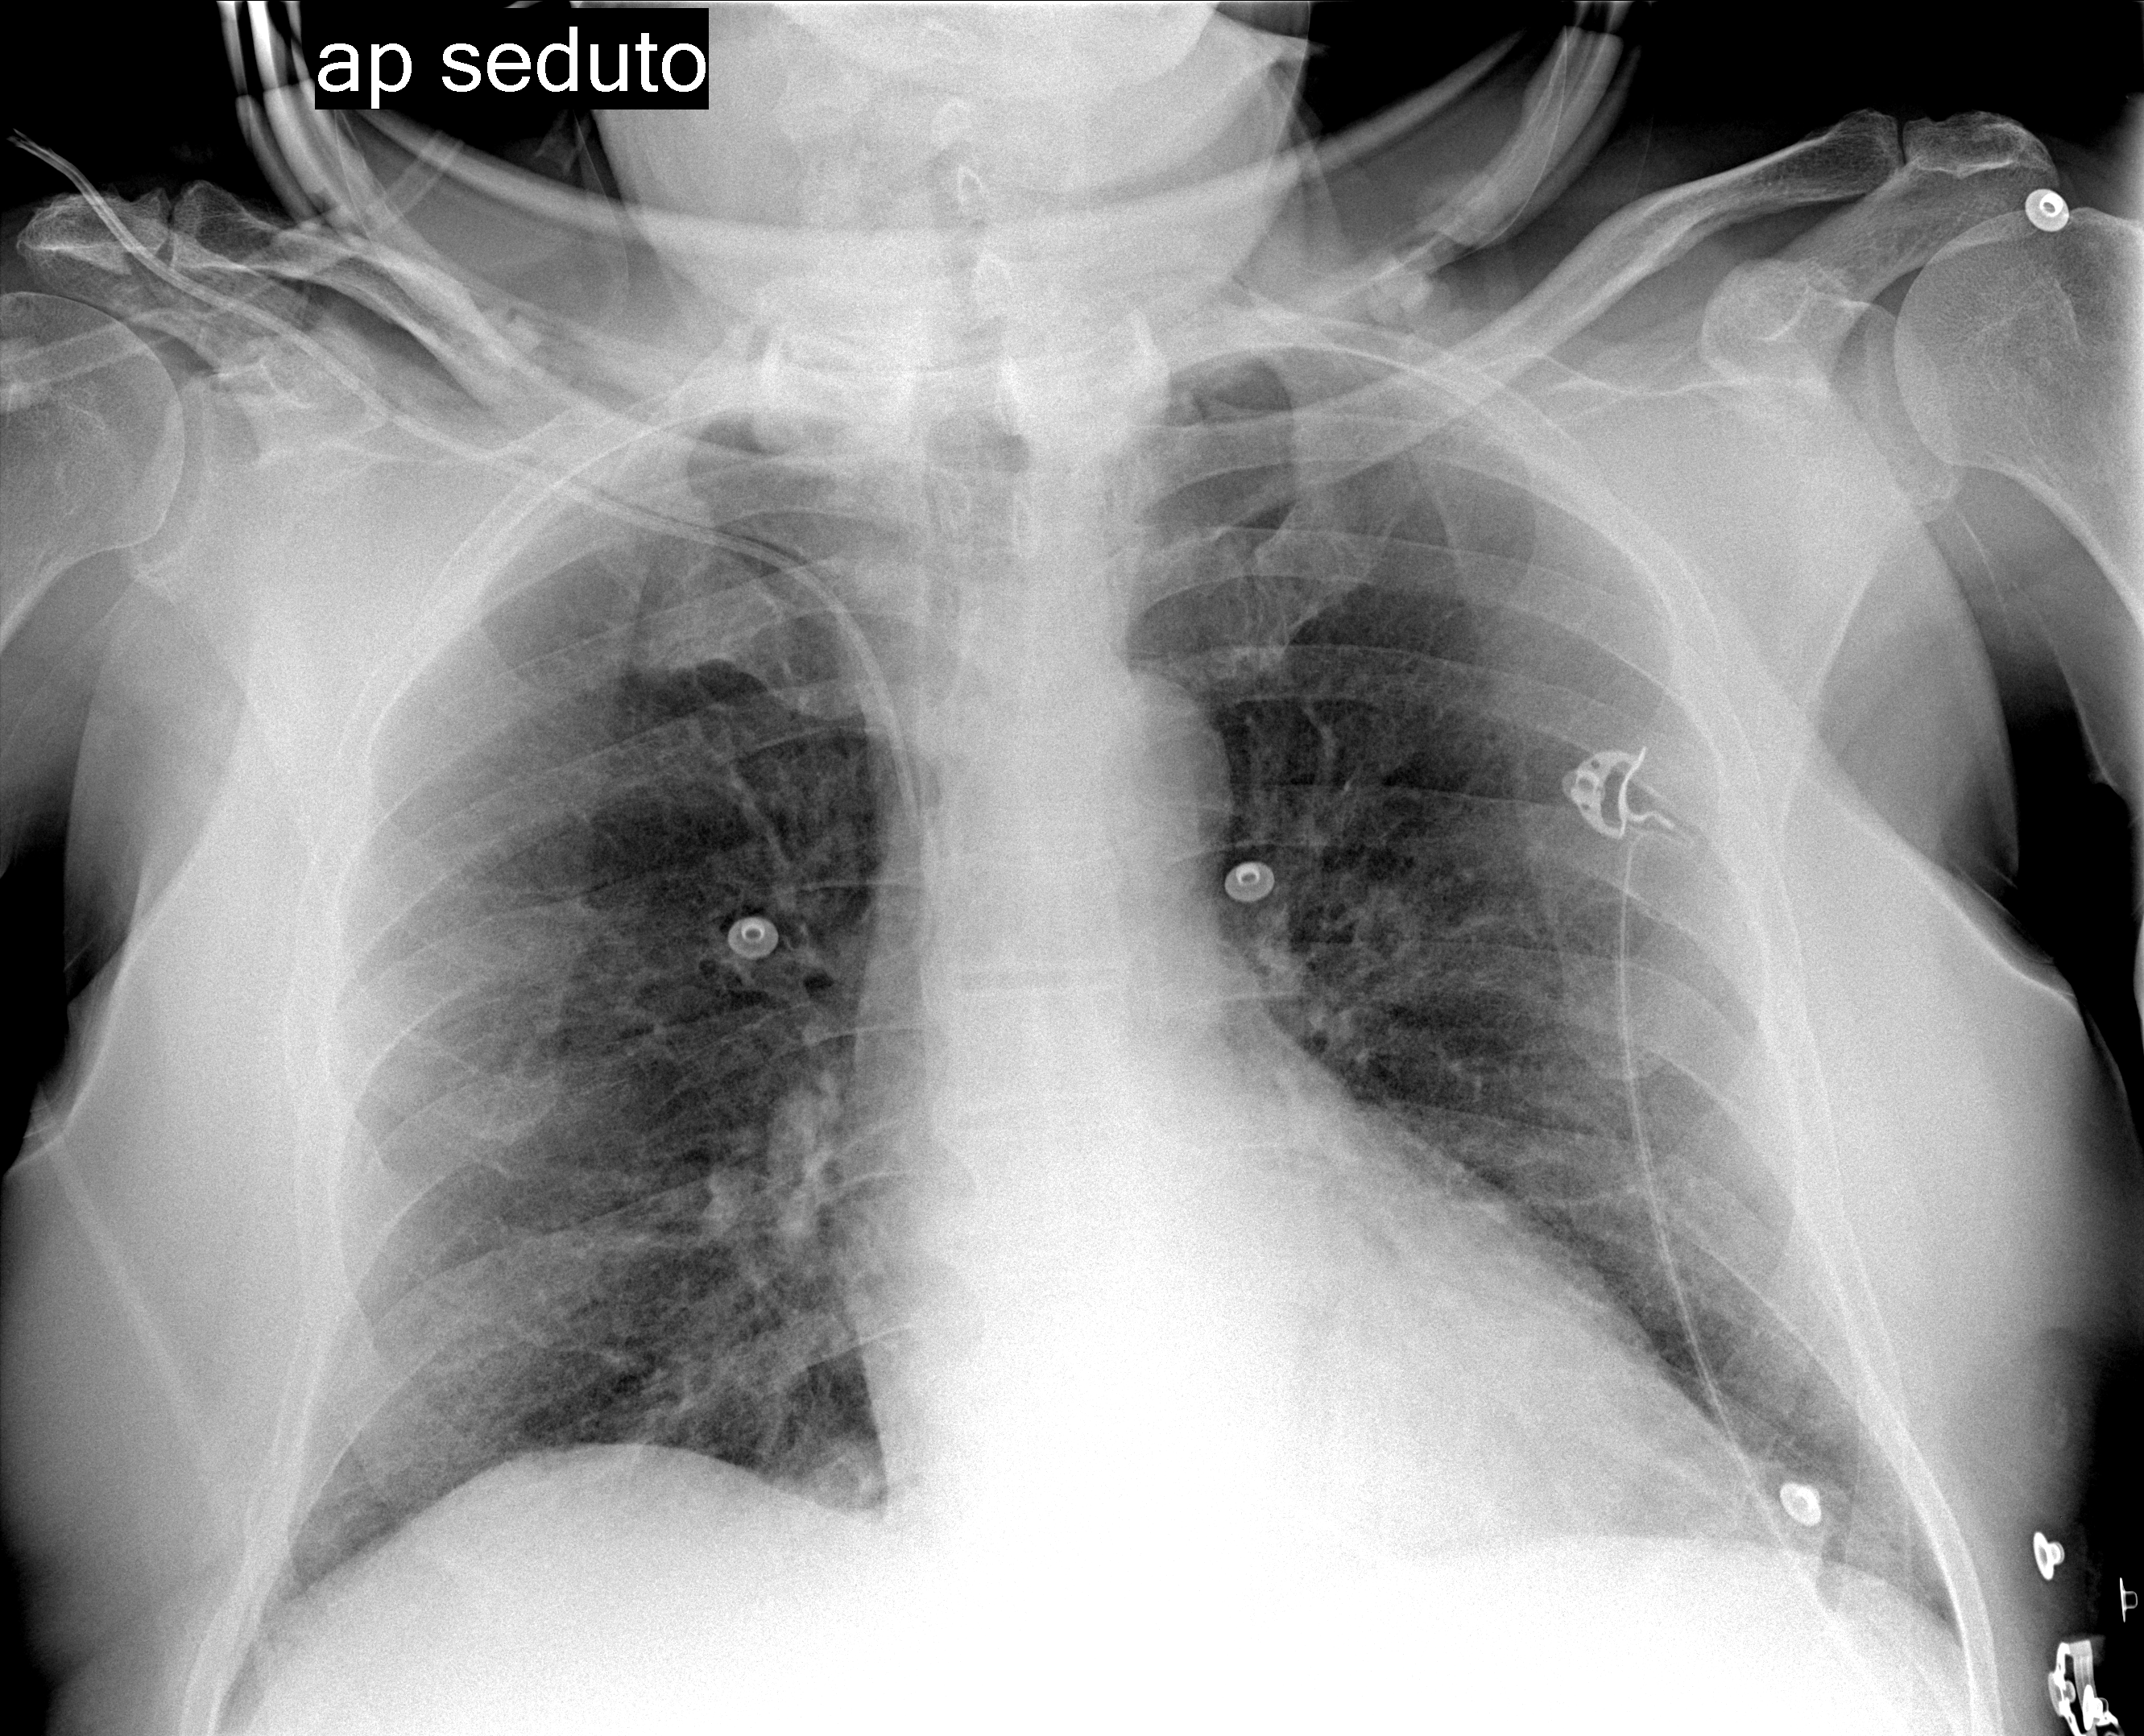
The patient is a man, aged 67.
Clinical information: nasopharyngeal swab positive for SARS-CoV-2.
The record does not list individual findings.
Radiograph of the thorax, anteroposterior (AP) projection.
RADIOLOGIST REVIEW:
Radiological finding recorded.